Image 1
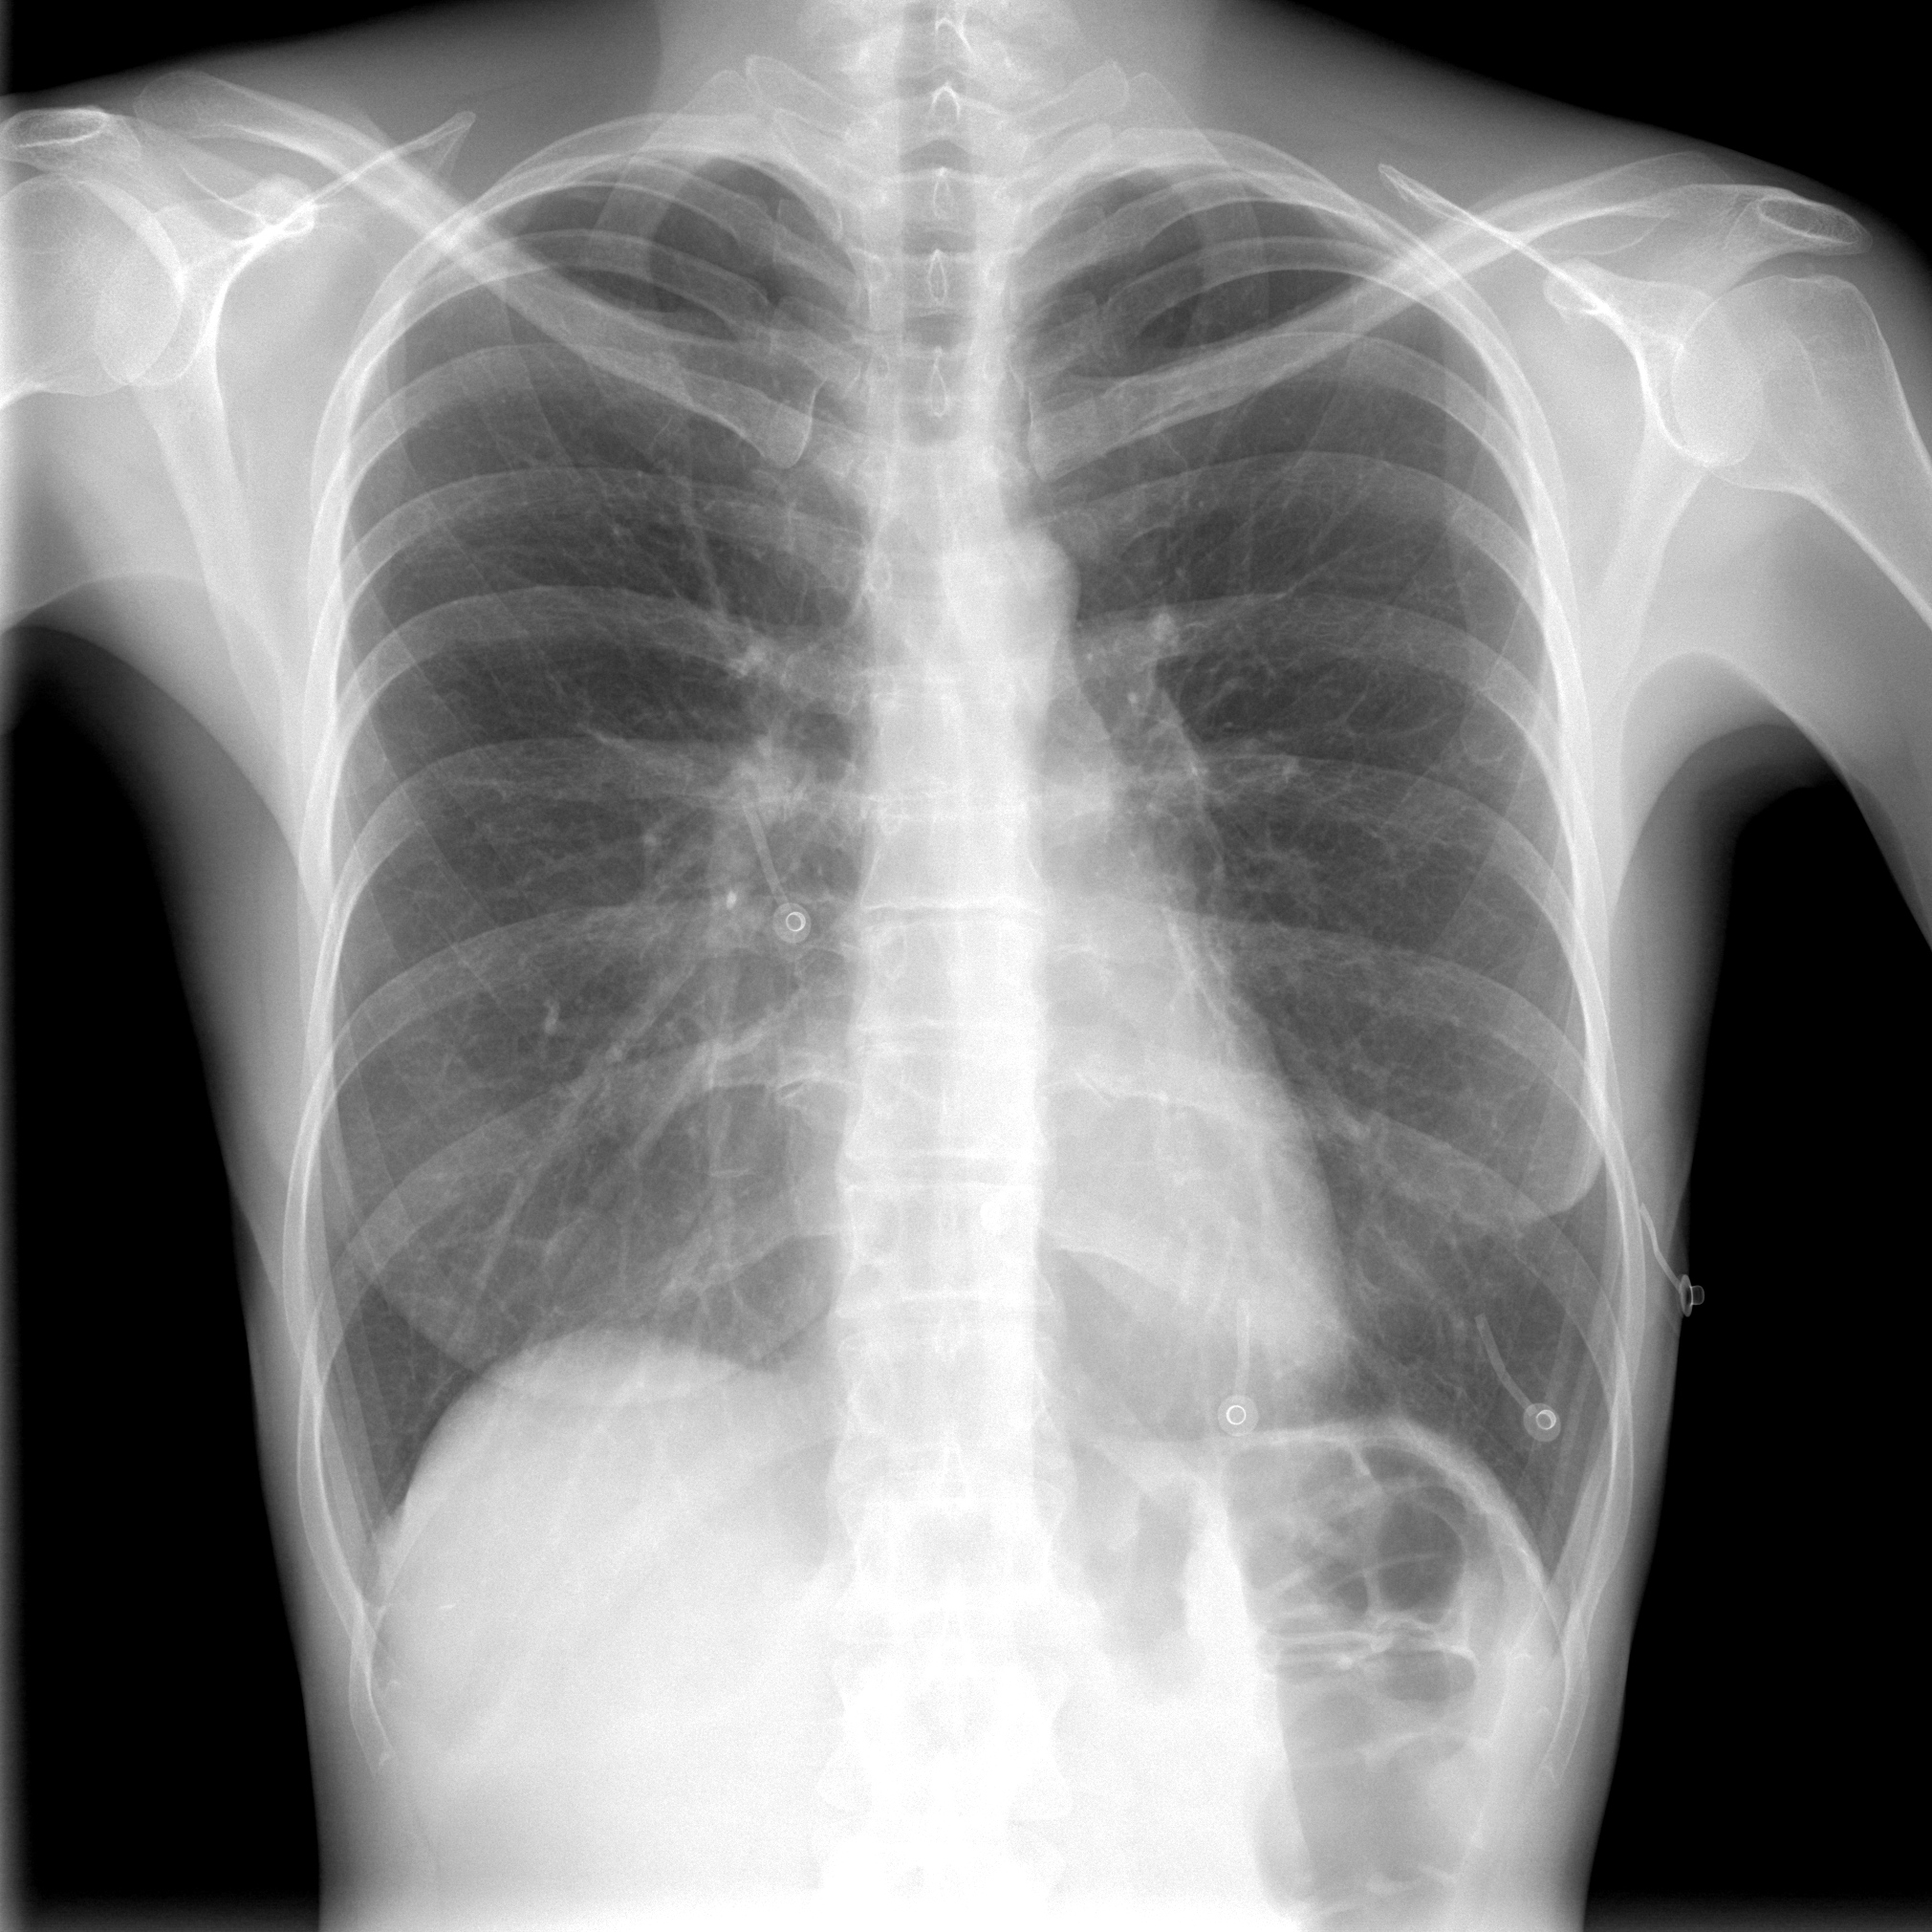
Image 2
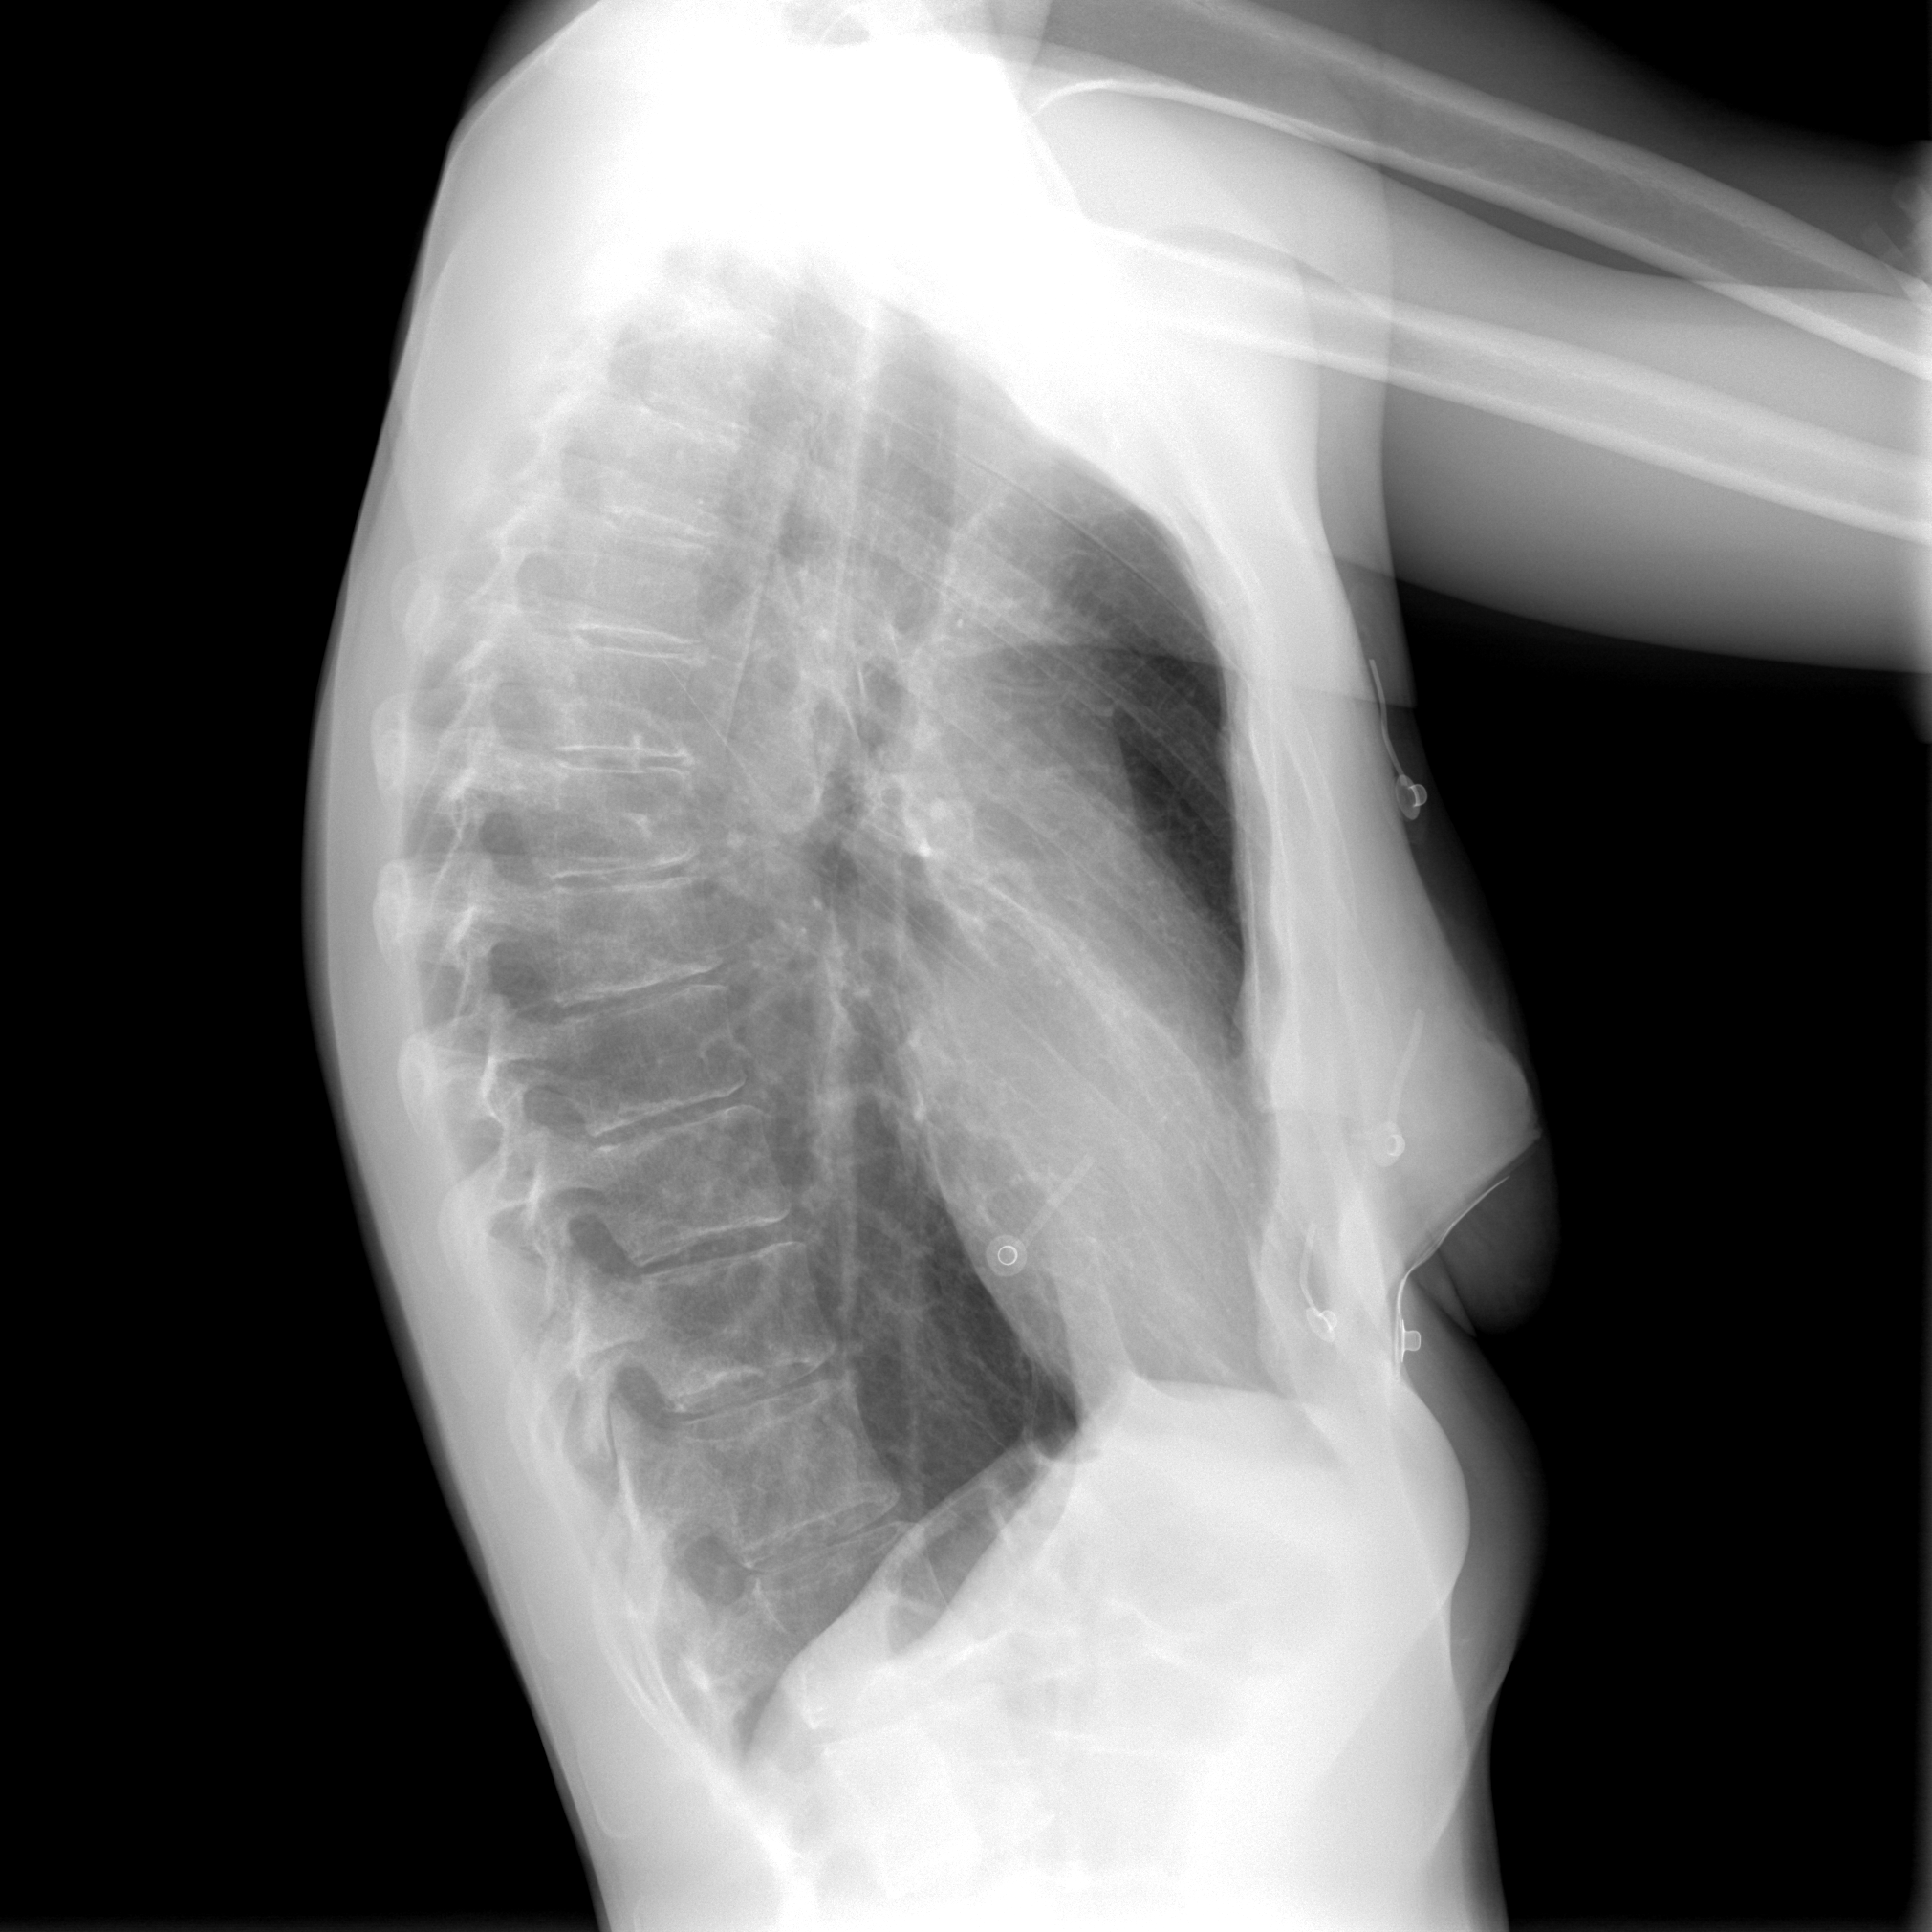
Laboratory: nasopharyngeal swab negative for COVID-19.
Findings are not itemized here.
Two chest films of the same patient: PA (Image 1), lateral (Image 2).
No apparent lung pathology was recorded.